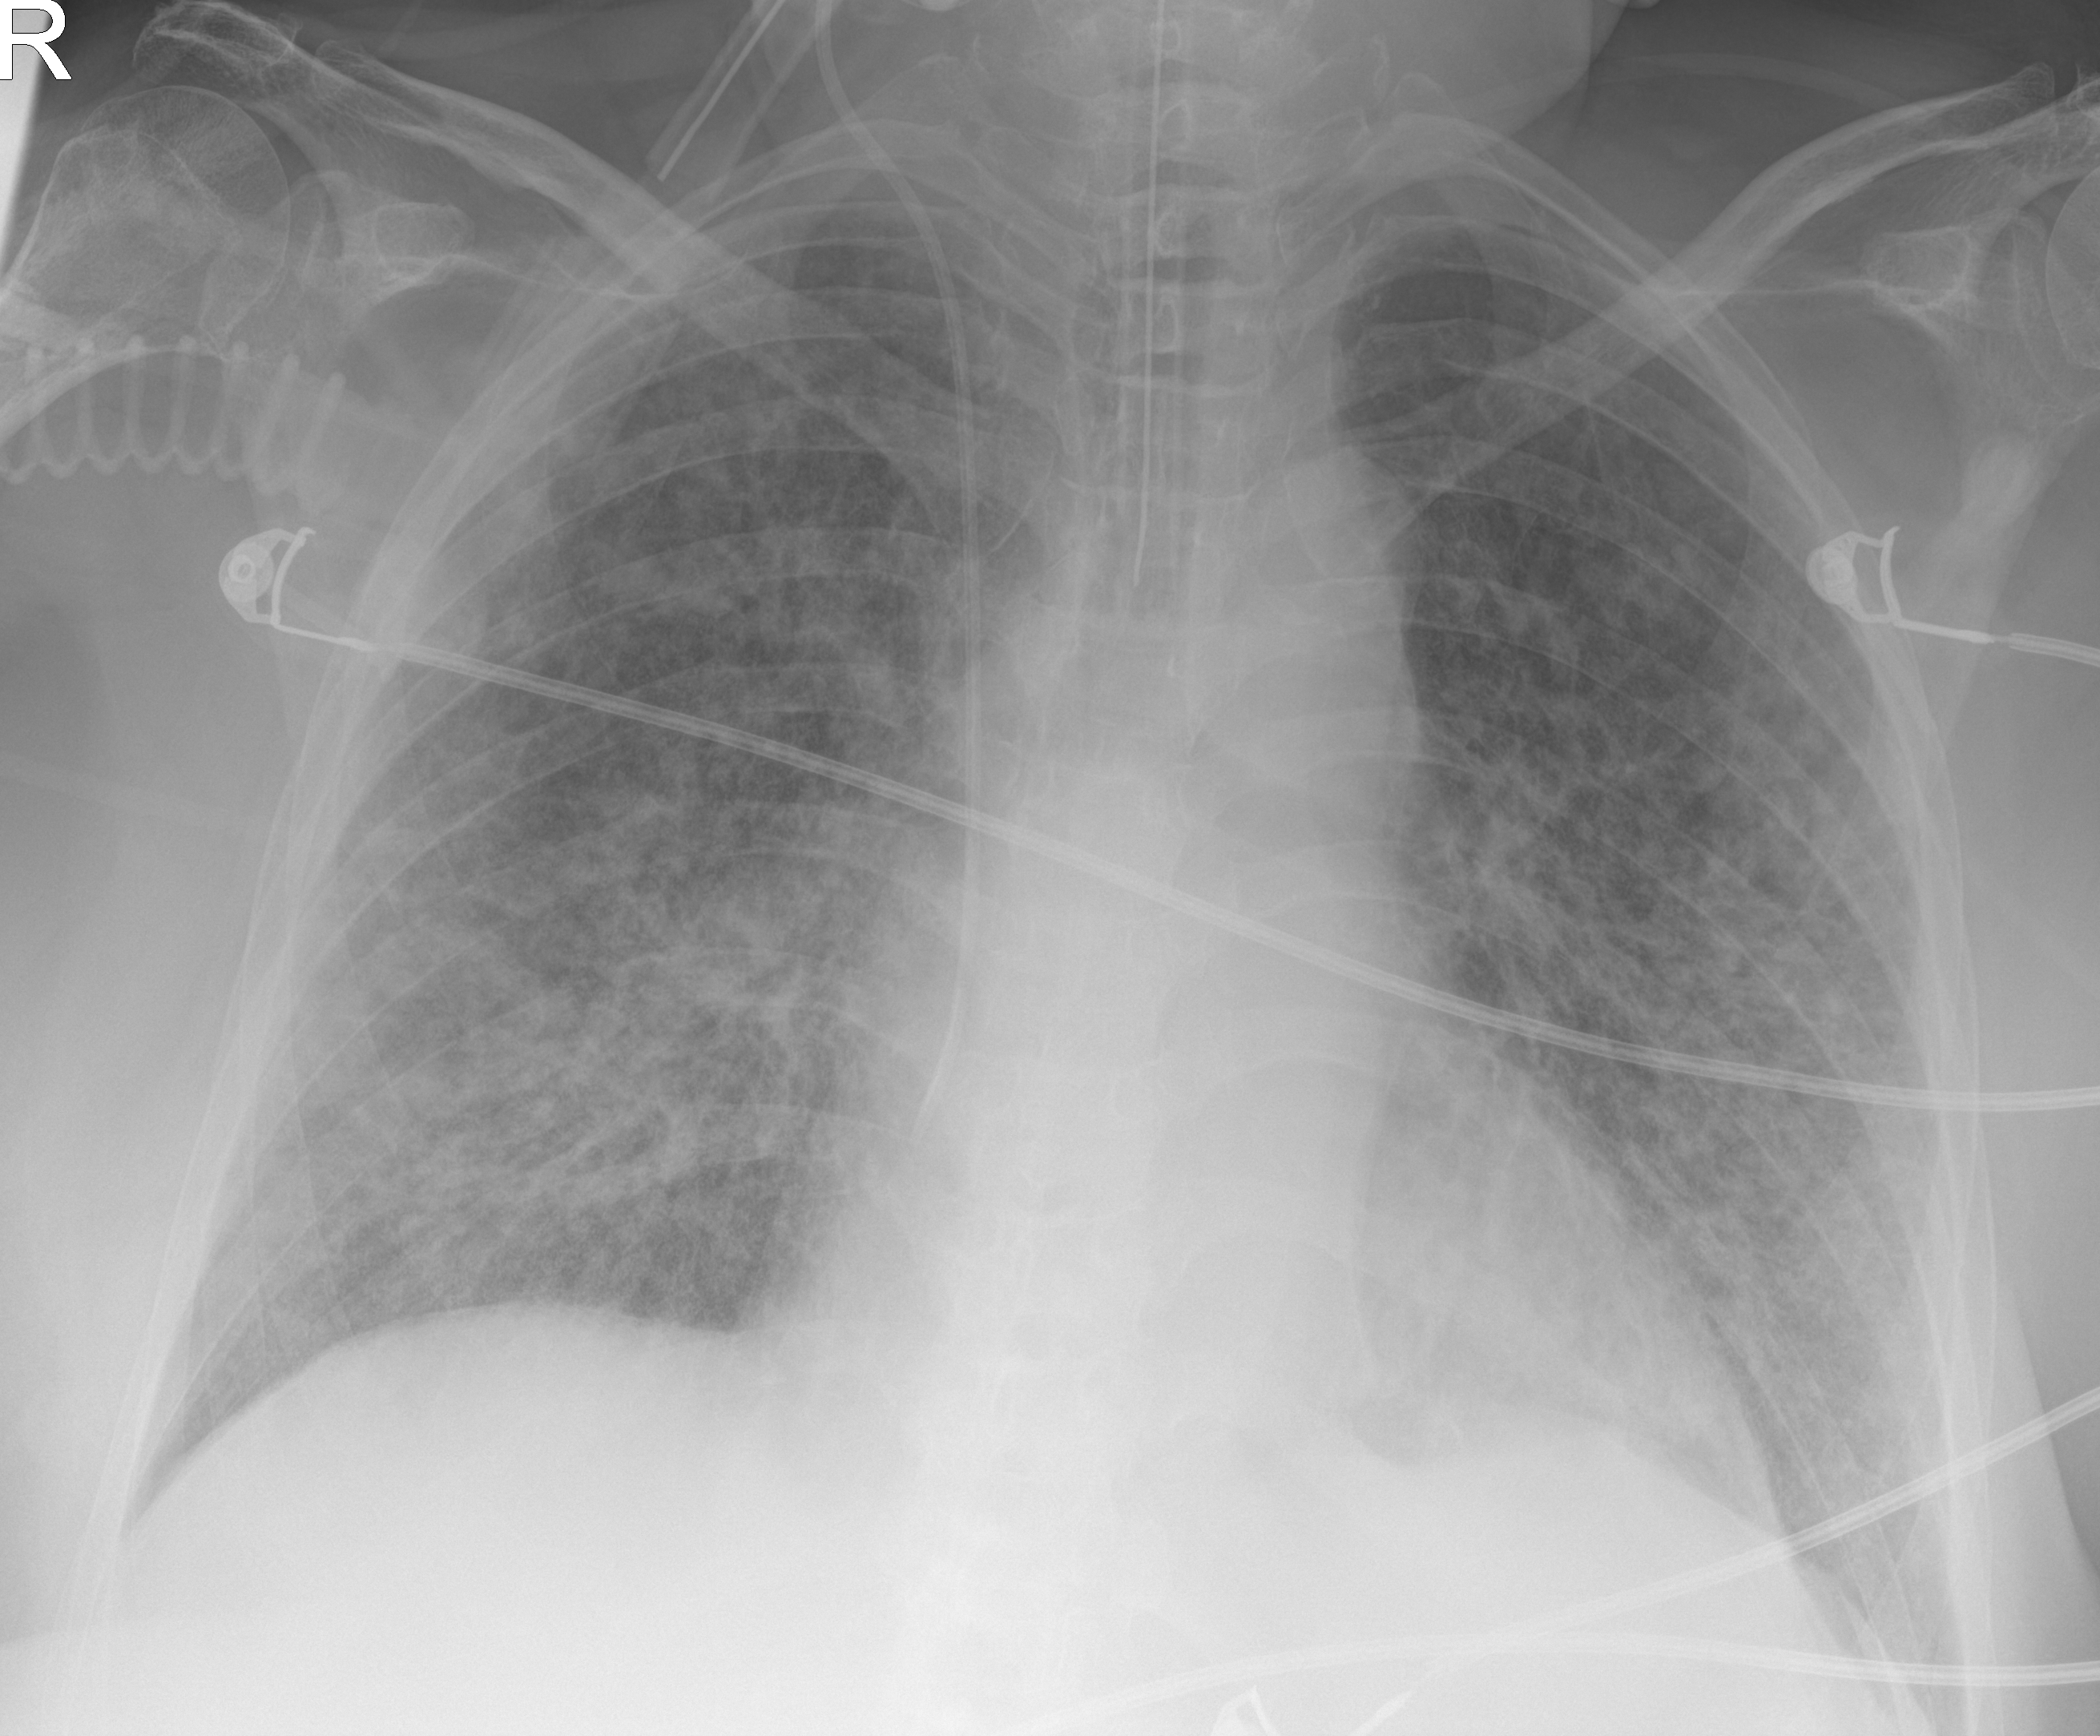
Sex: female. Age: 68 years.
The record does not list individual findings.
This is a chest radiograph in the AP projection.
The patient tested positive for COVID-19 on a nasopharyngeal swab.